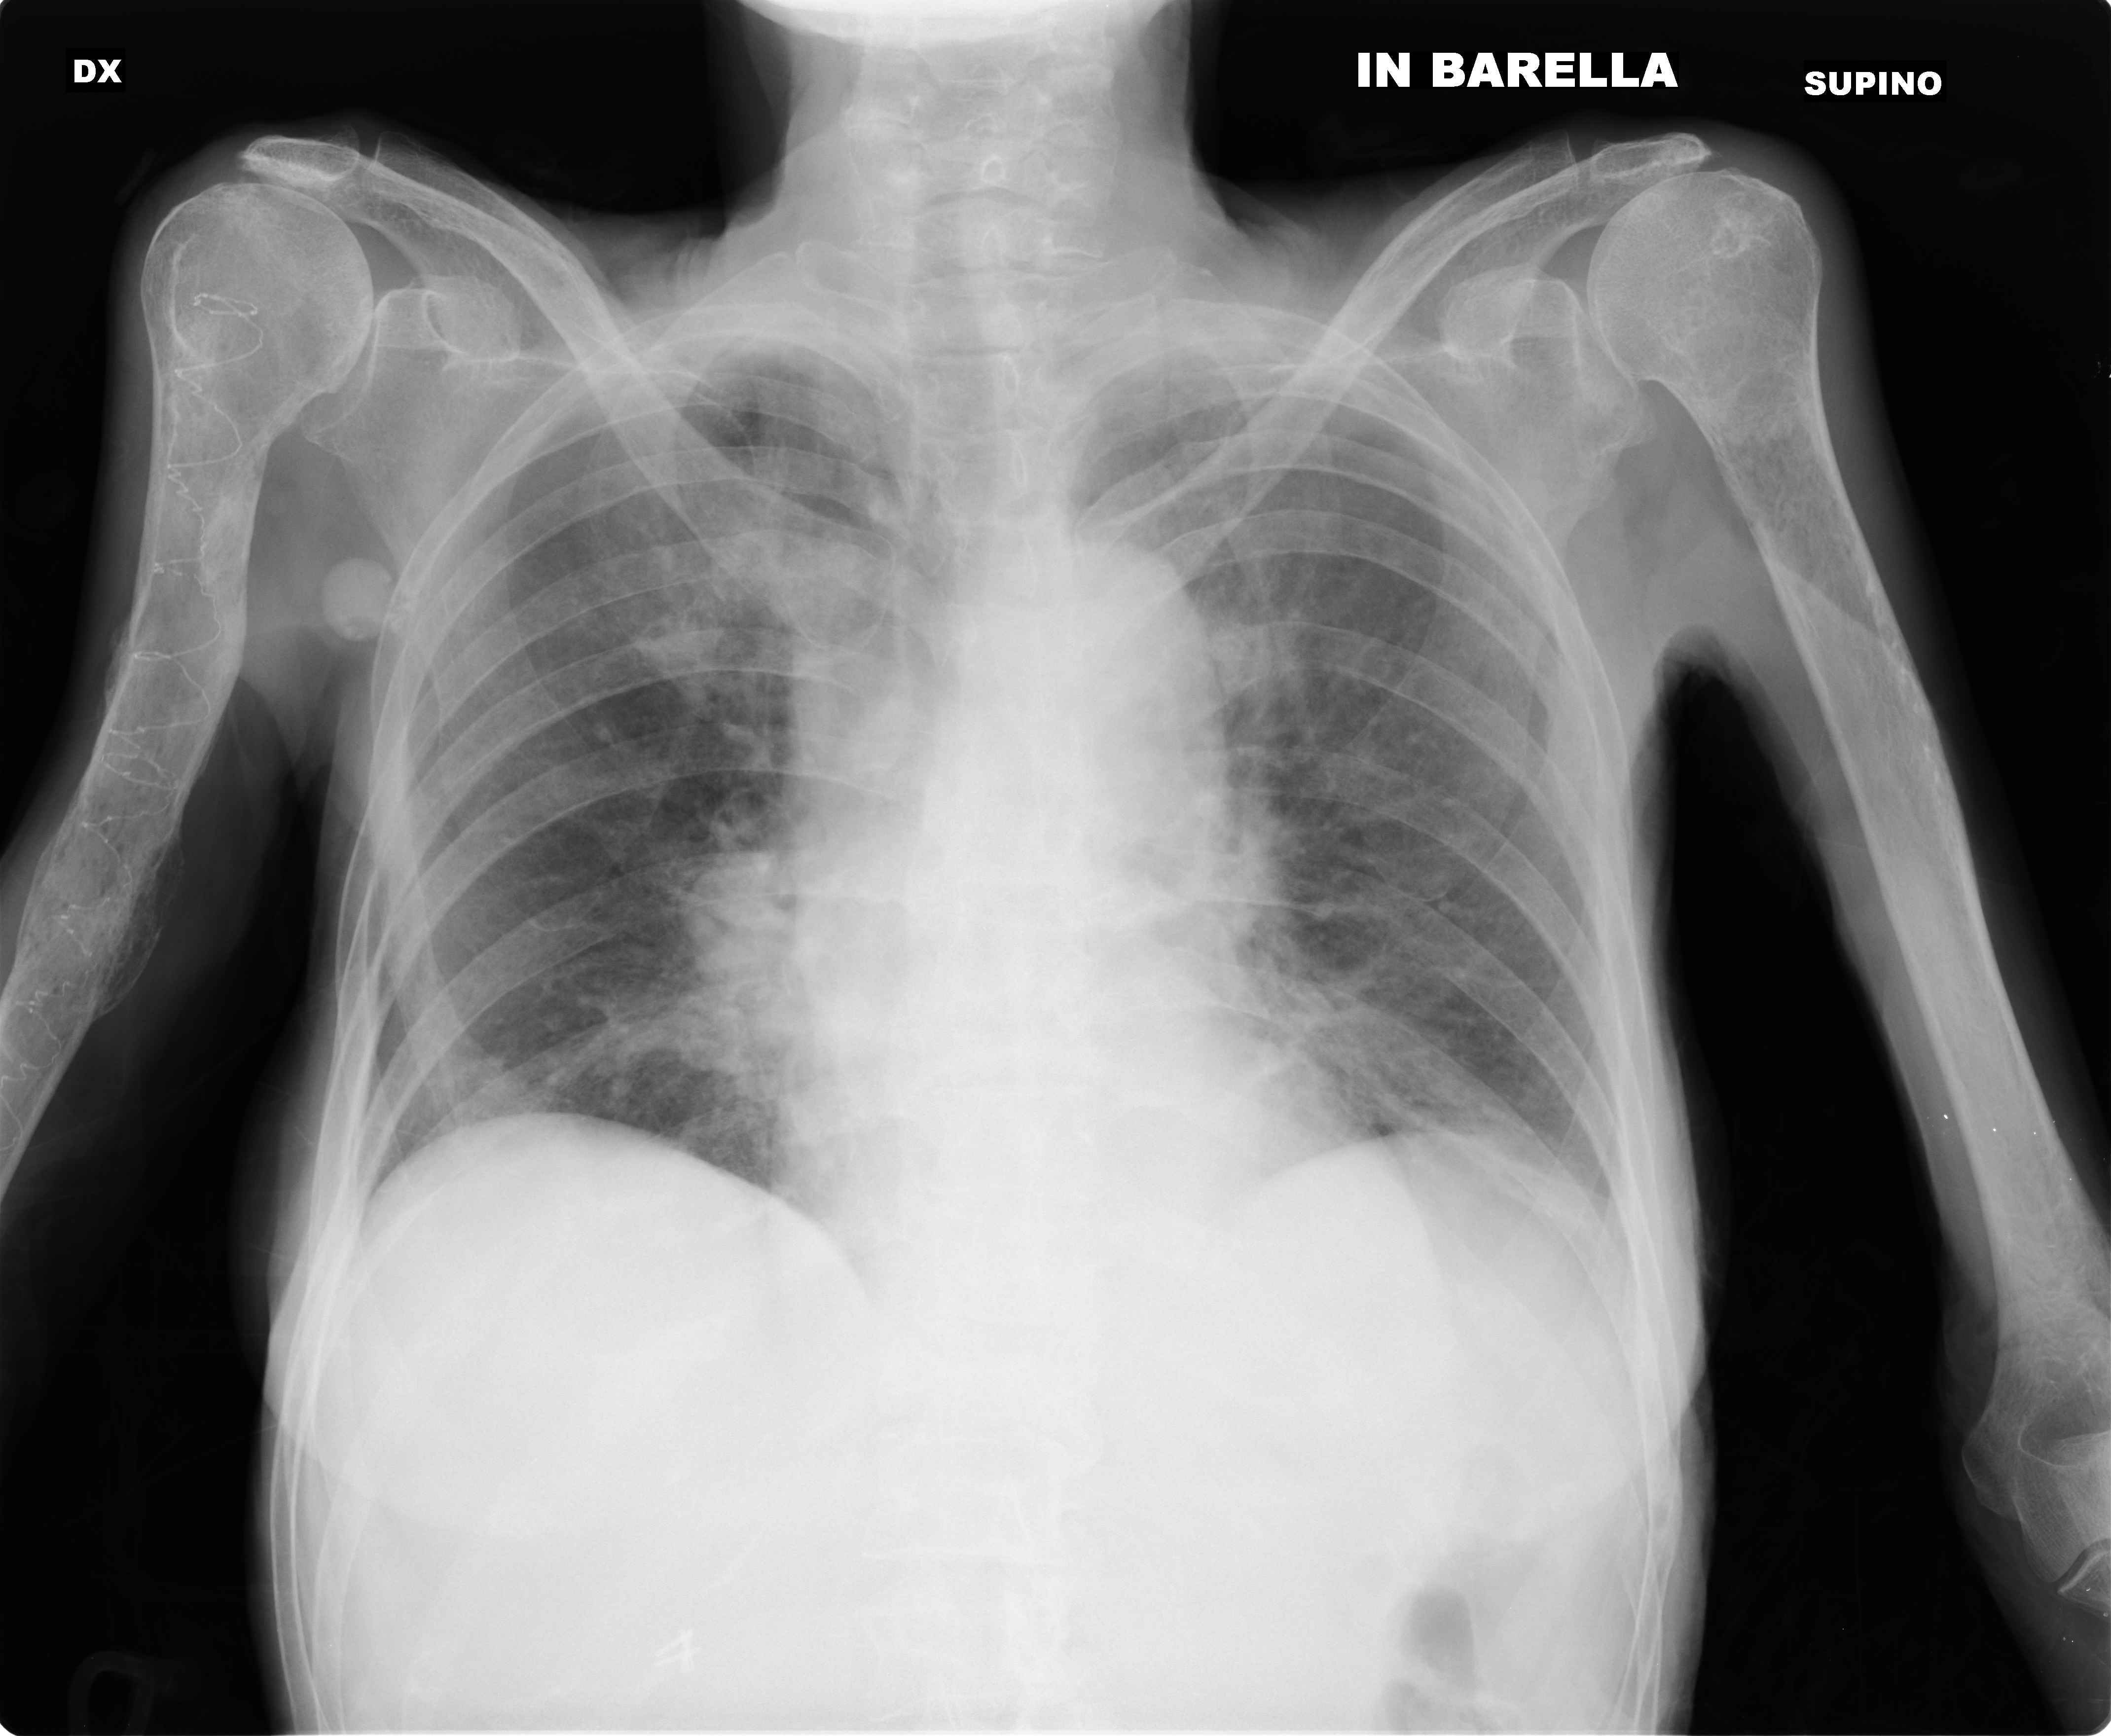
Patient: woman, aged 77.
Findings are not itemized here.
Examination: chest radiograph.
Radiologists recorded an abnormal finding.
The patient tested negative for COVID-19 on a nasopharyngeal swab.